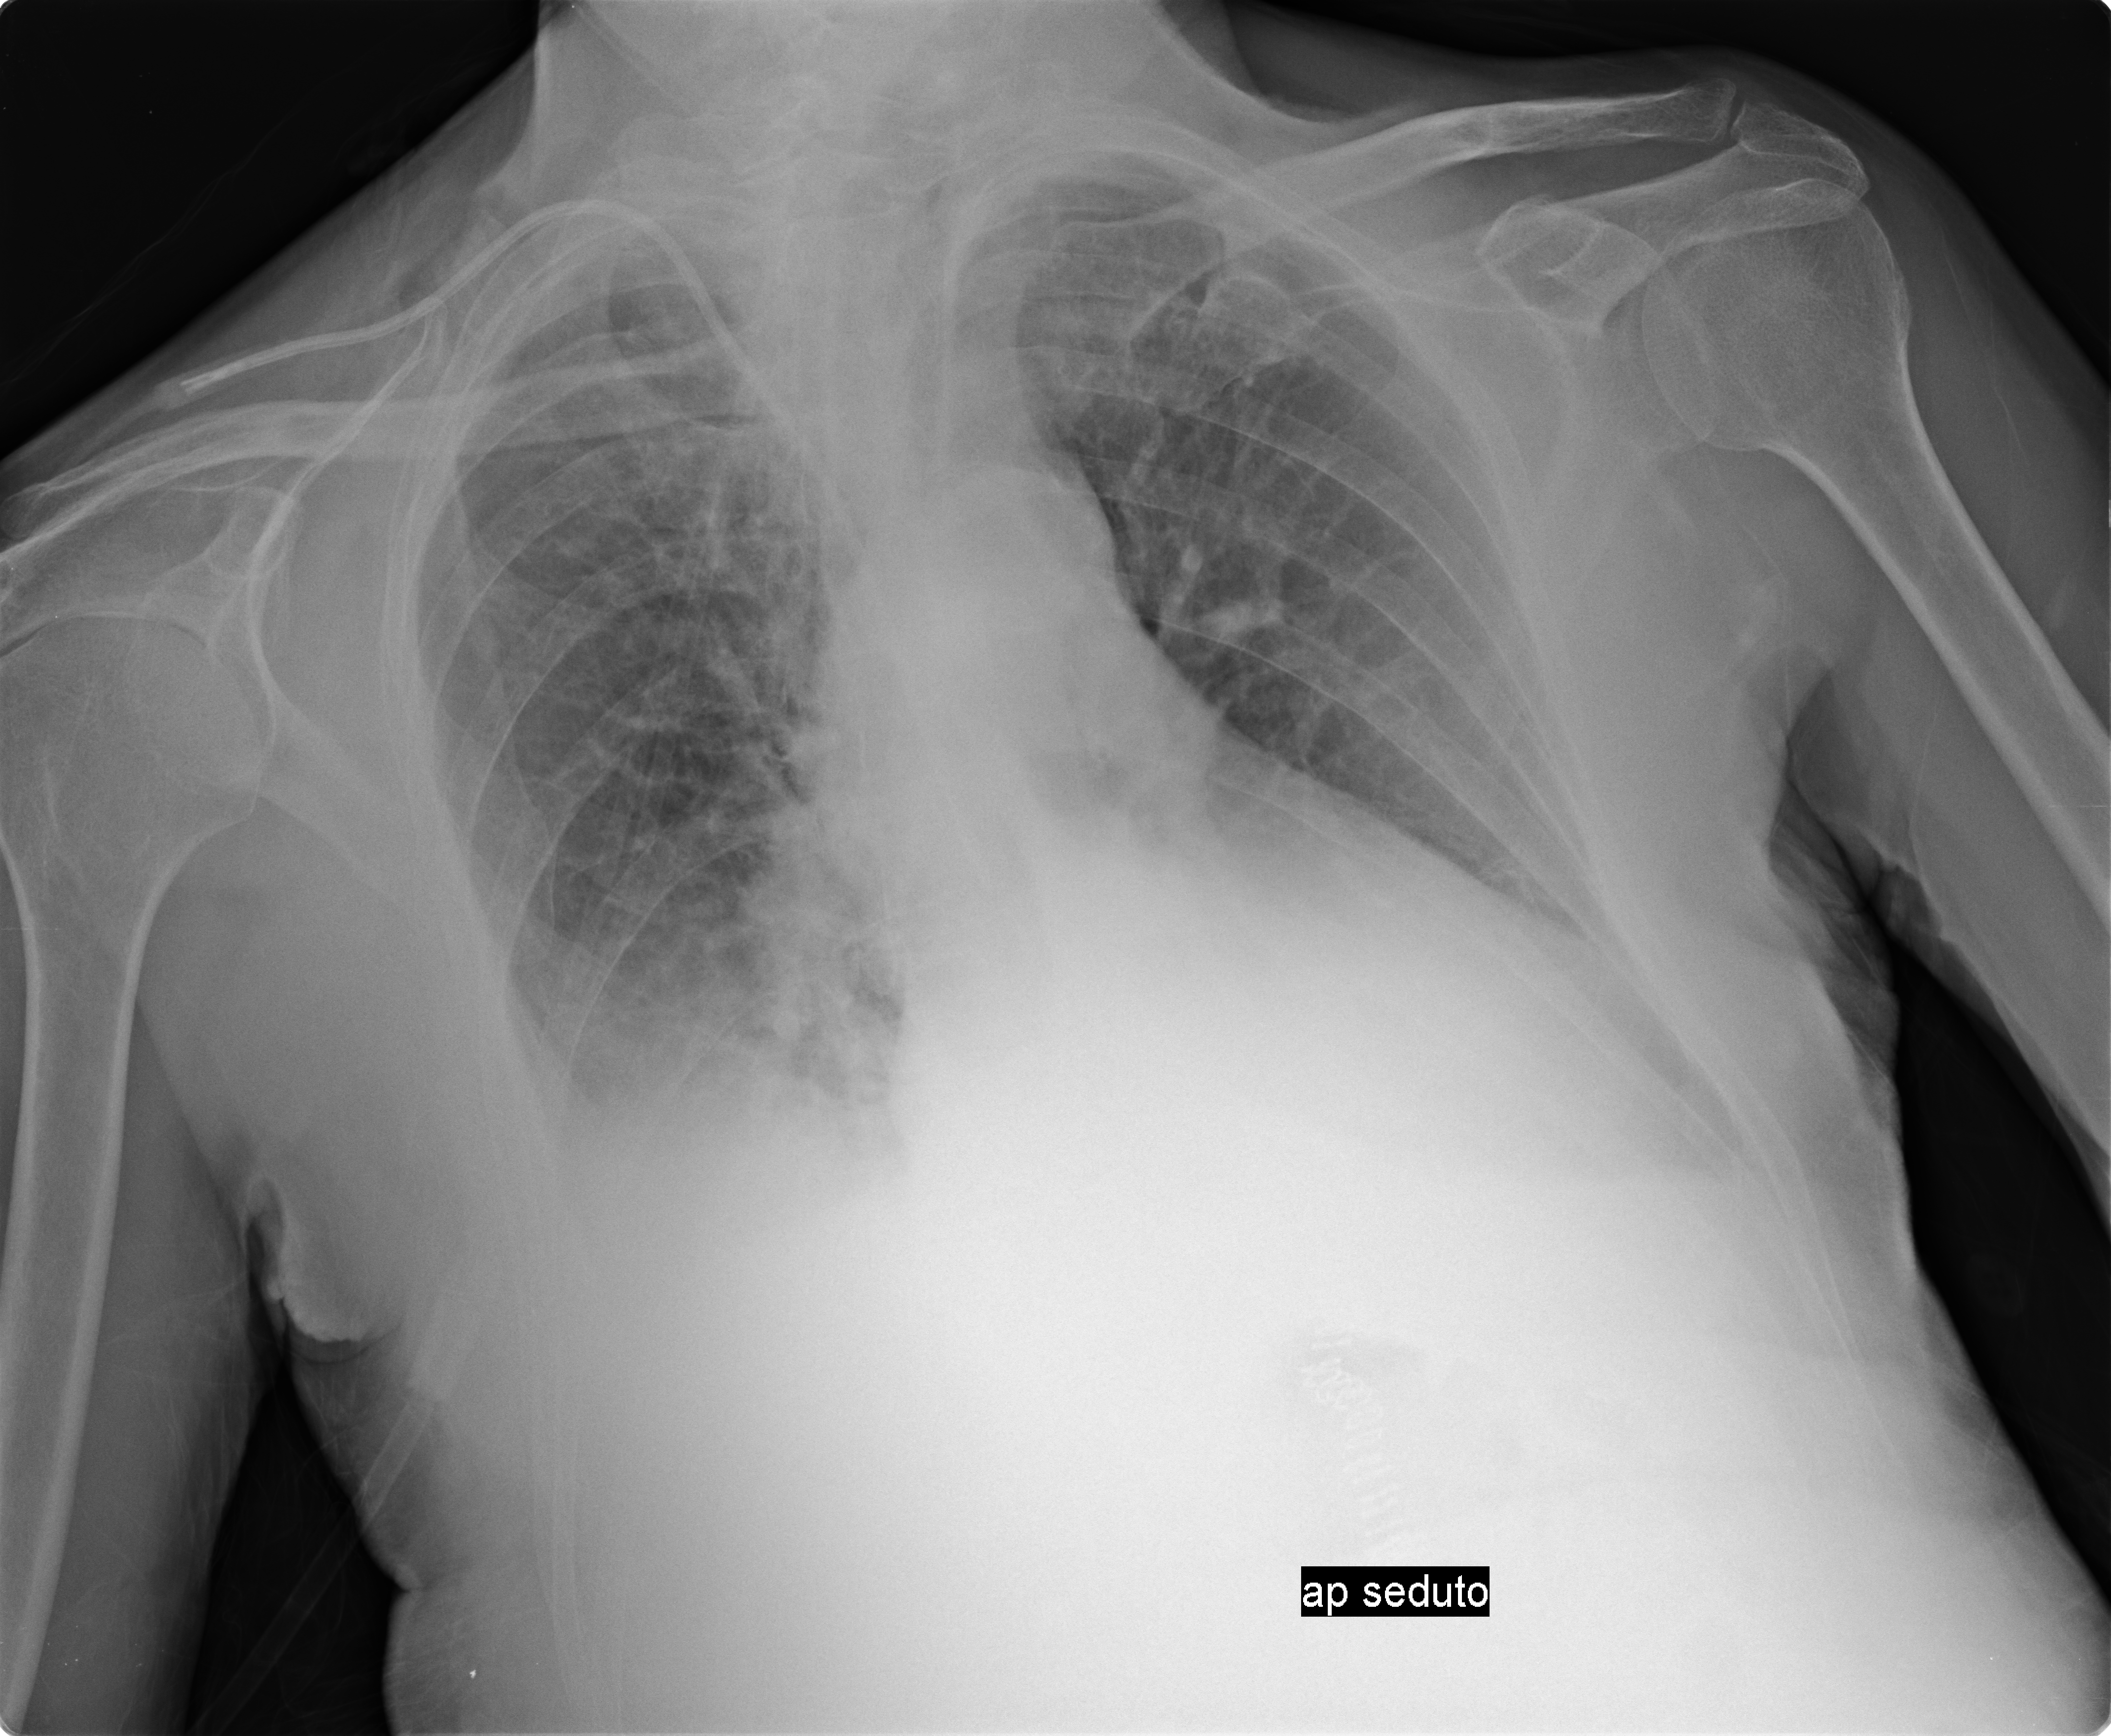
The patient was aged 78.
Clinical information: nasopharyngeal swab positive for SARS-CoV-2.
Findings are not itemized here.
{
  "exam": "chest radiograph",
  "sex": "male",
  "radiologist_review": "radiological finding recorded"
}